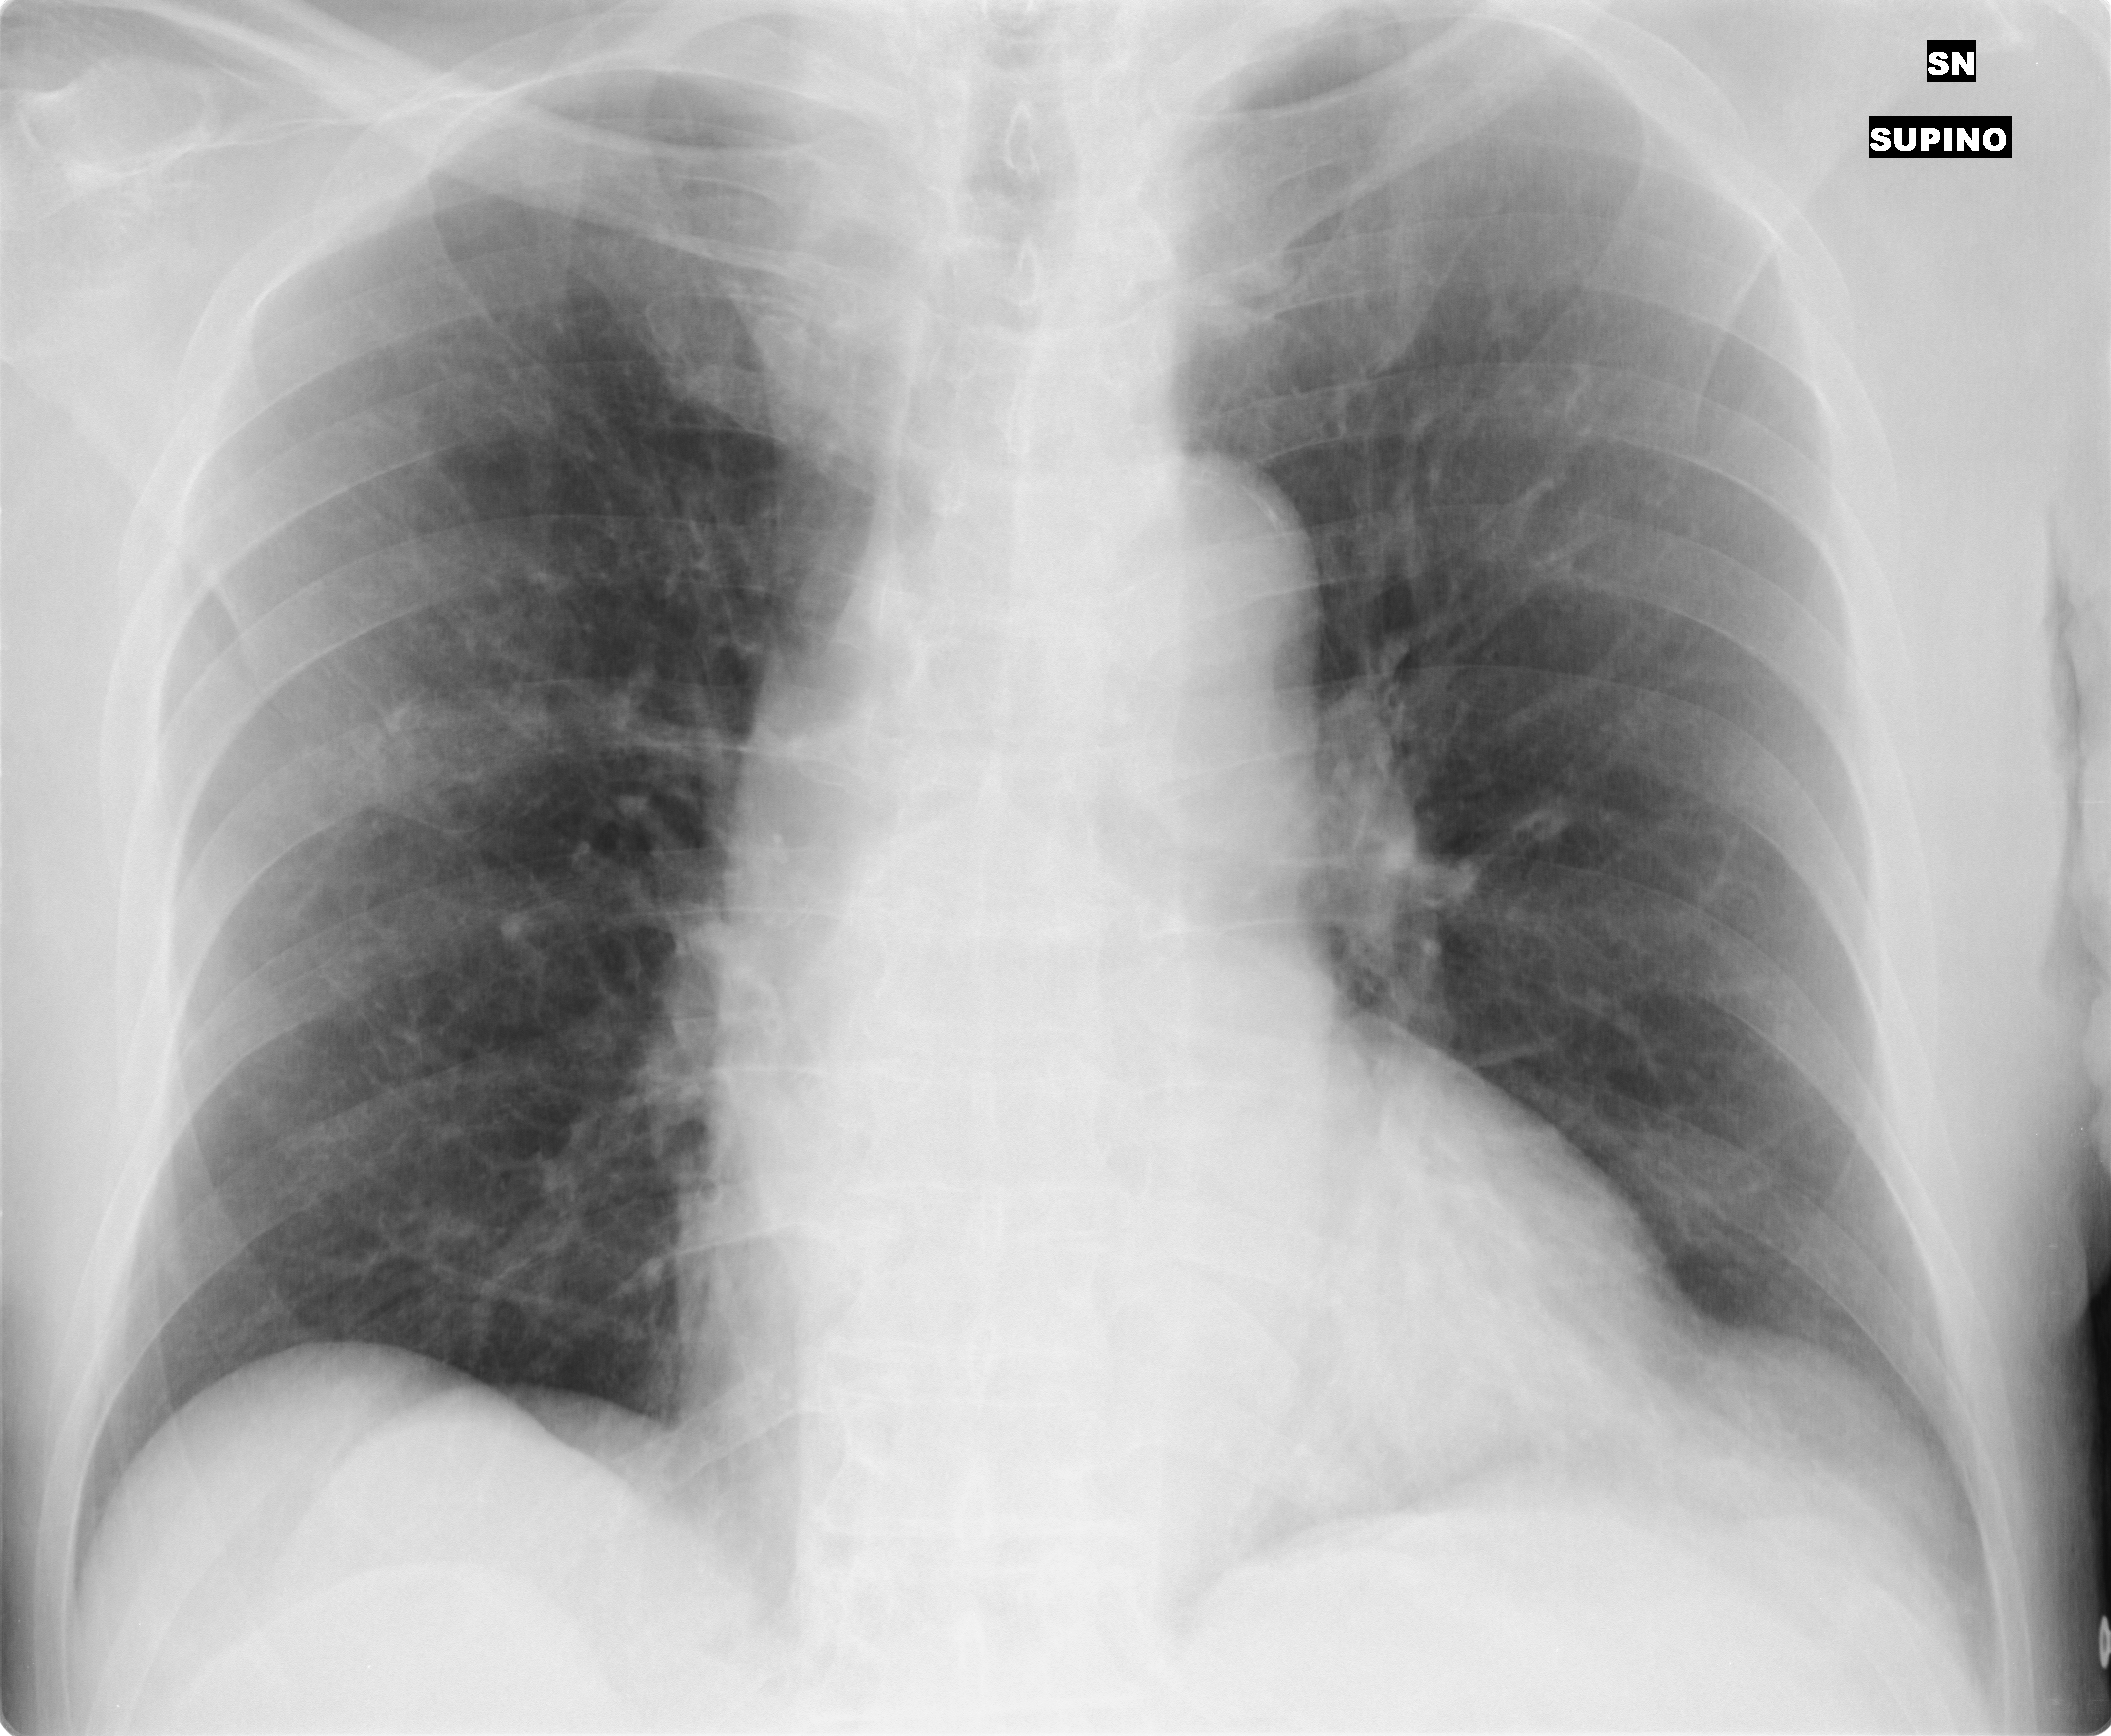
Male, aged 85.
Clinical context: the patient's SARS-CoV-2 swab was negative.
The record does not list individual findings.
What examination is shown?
Chest radiograph.
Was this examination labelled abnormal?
No. Radiologists classed the examination as showing no apparent lung pathology.